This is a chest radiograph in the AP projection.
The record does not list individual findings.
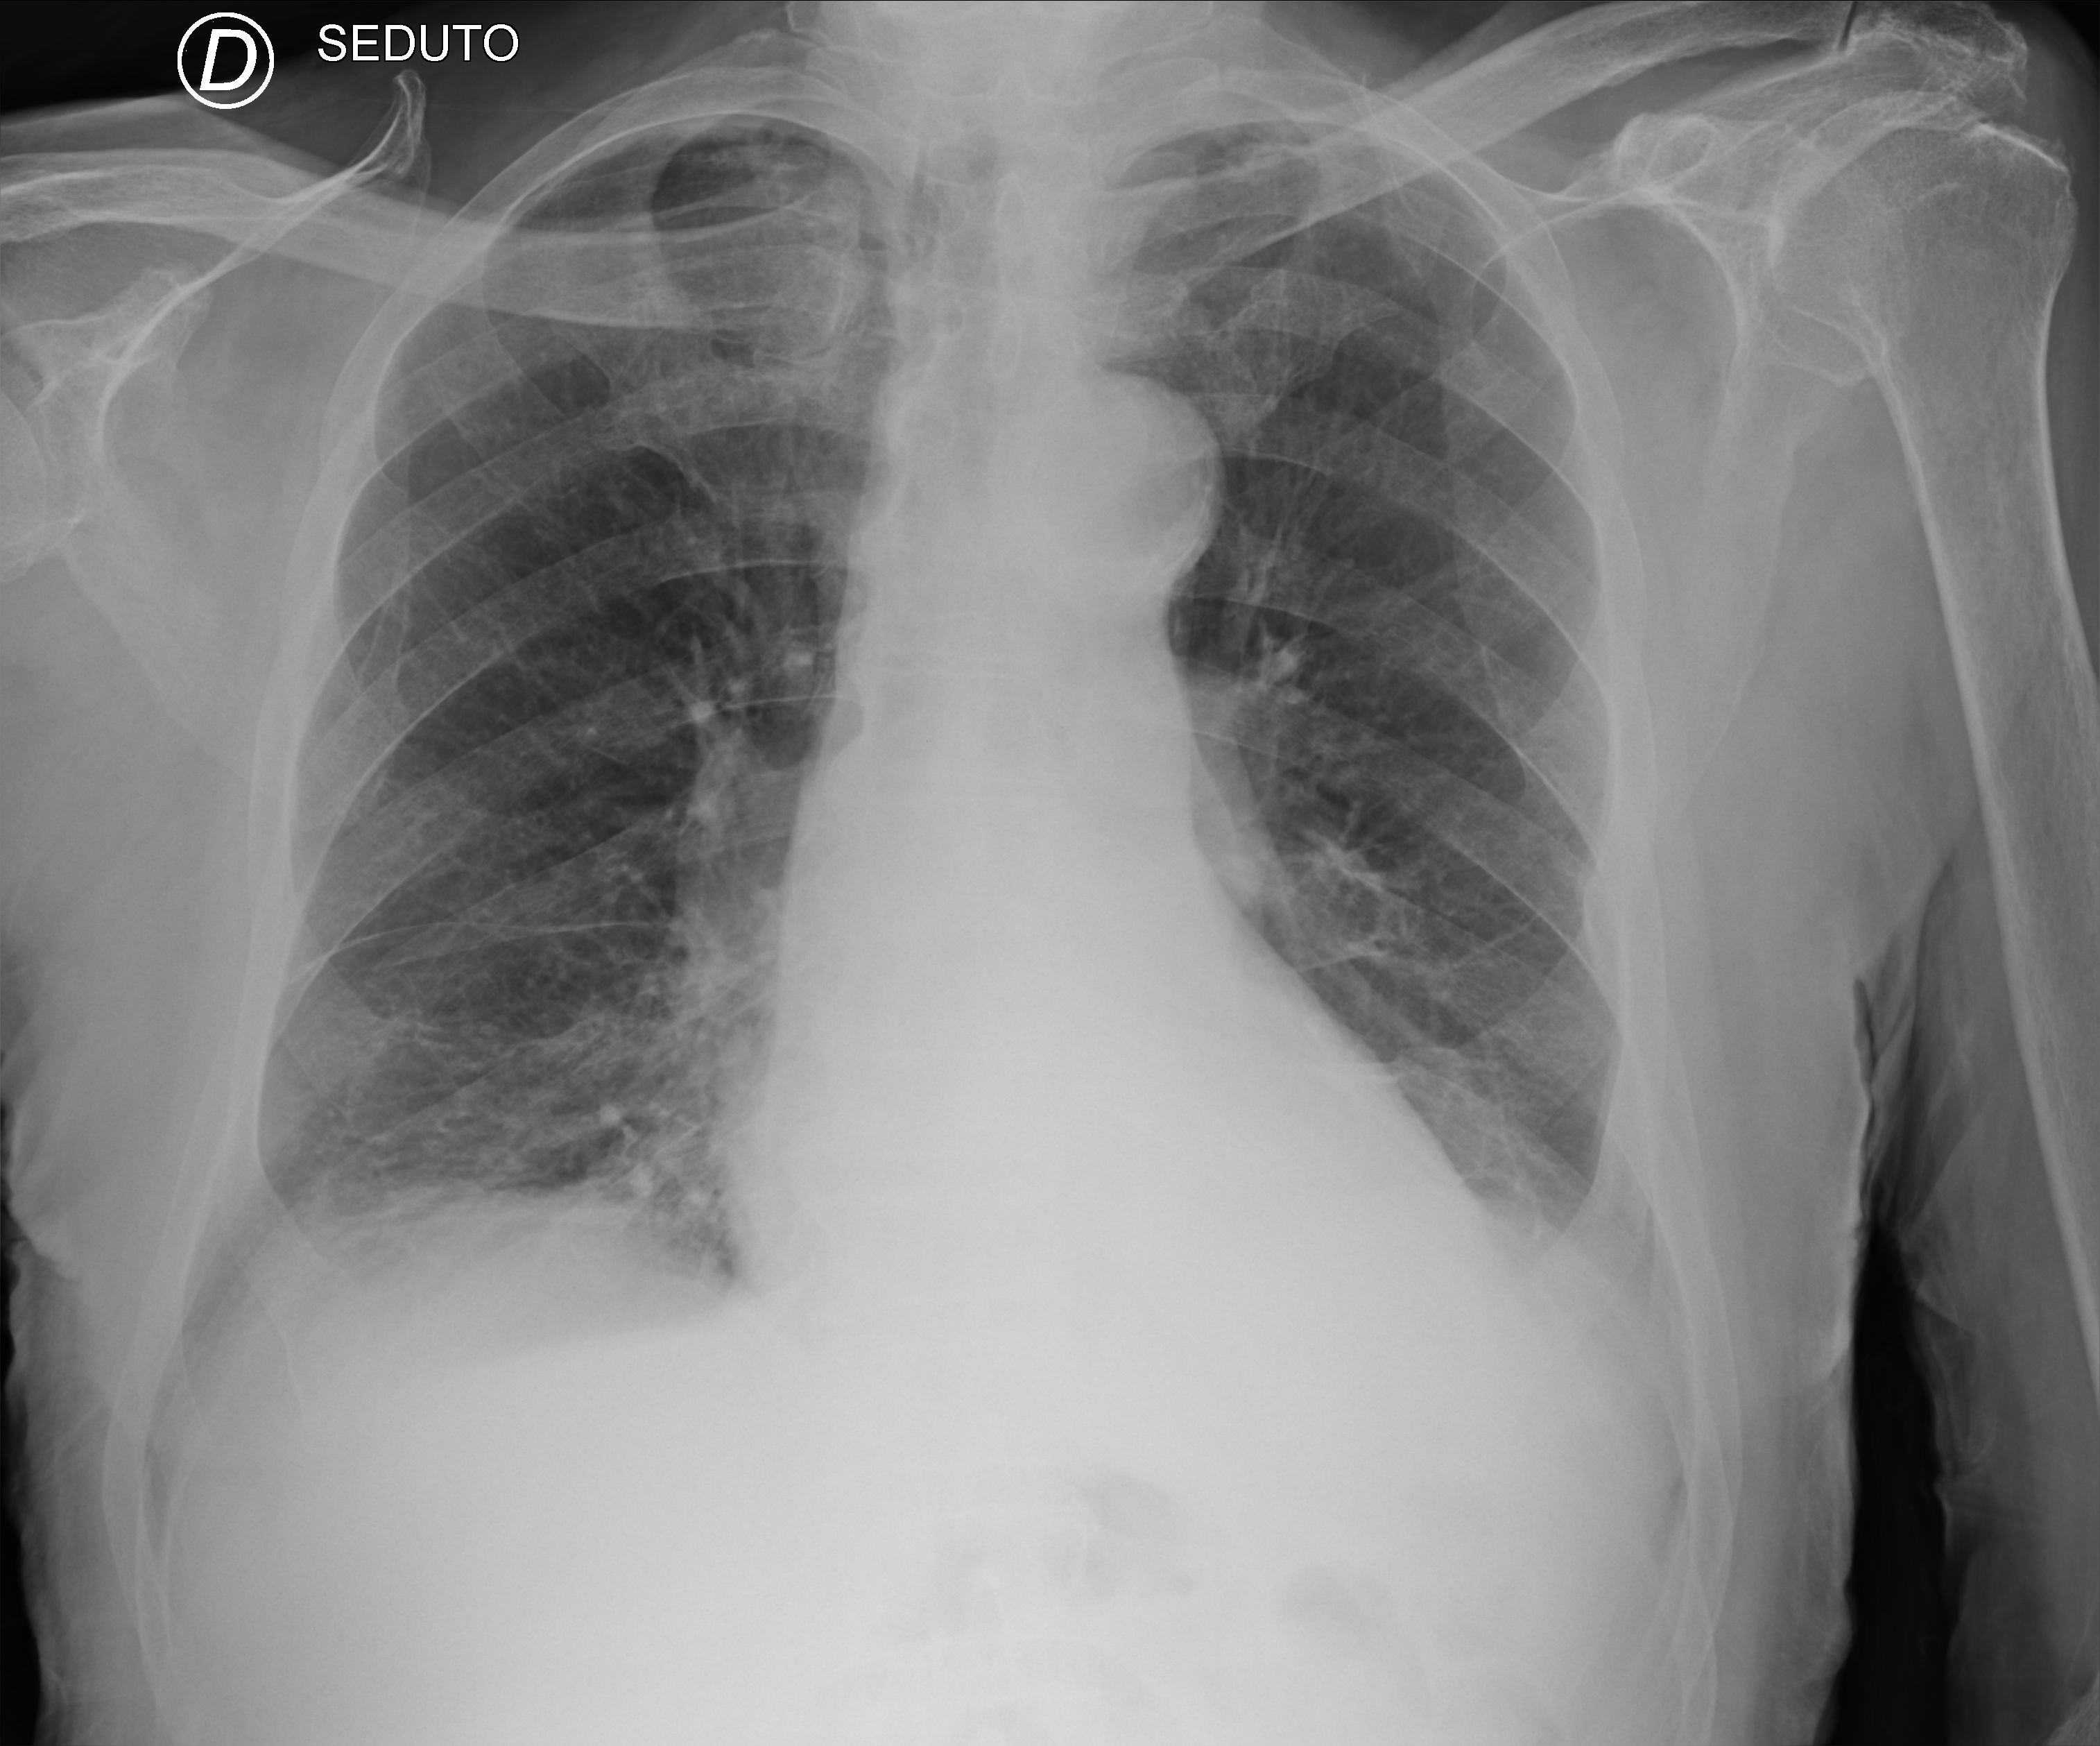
The patient tested negative for COVID-19 on a nasopharyngeal swab.
A radiological abnormality was recorded.